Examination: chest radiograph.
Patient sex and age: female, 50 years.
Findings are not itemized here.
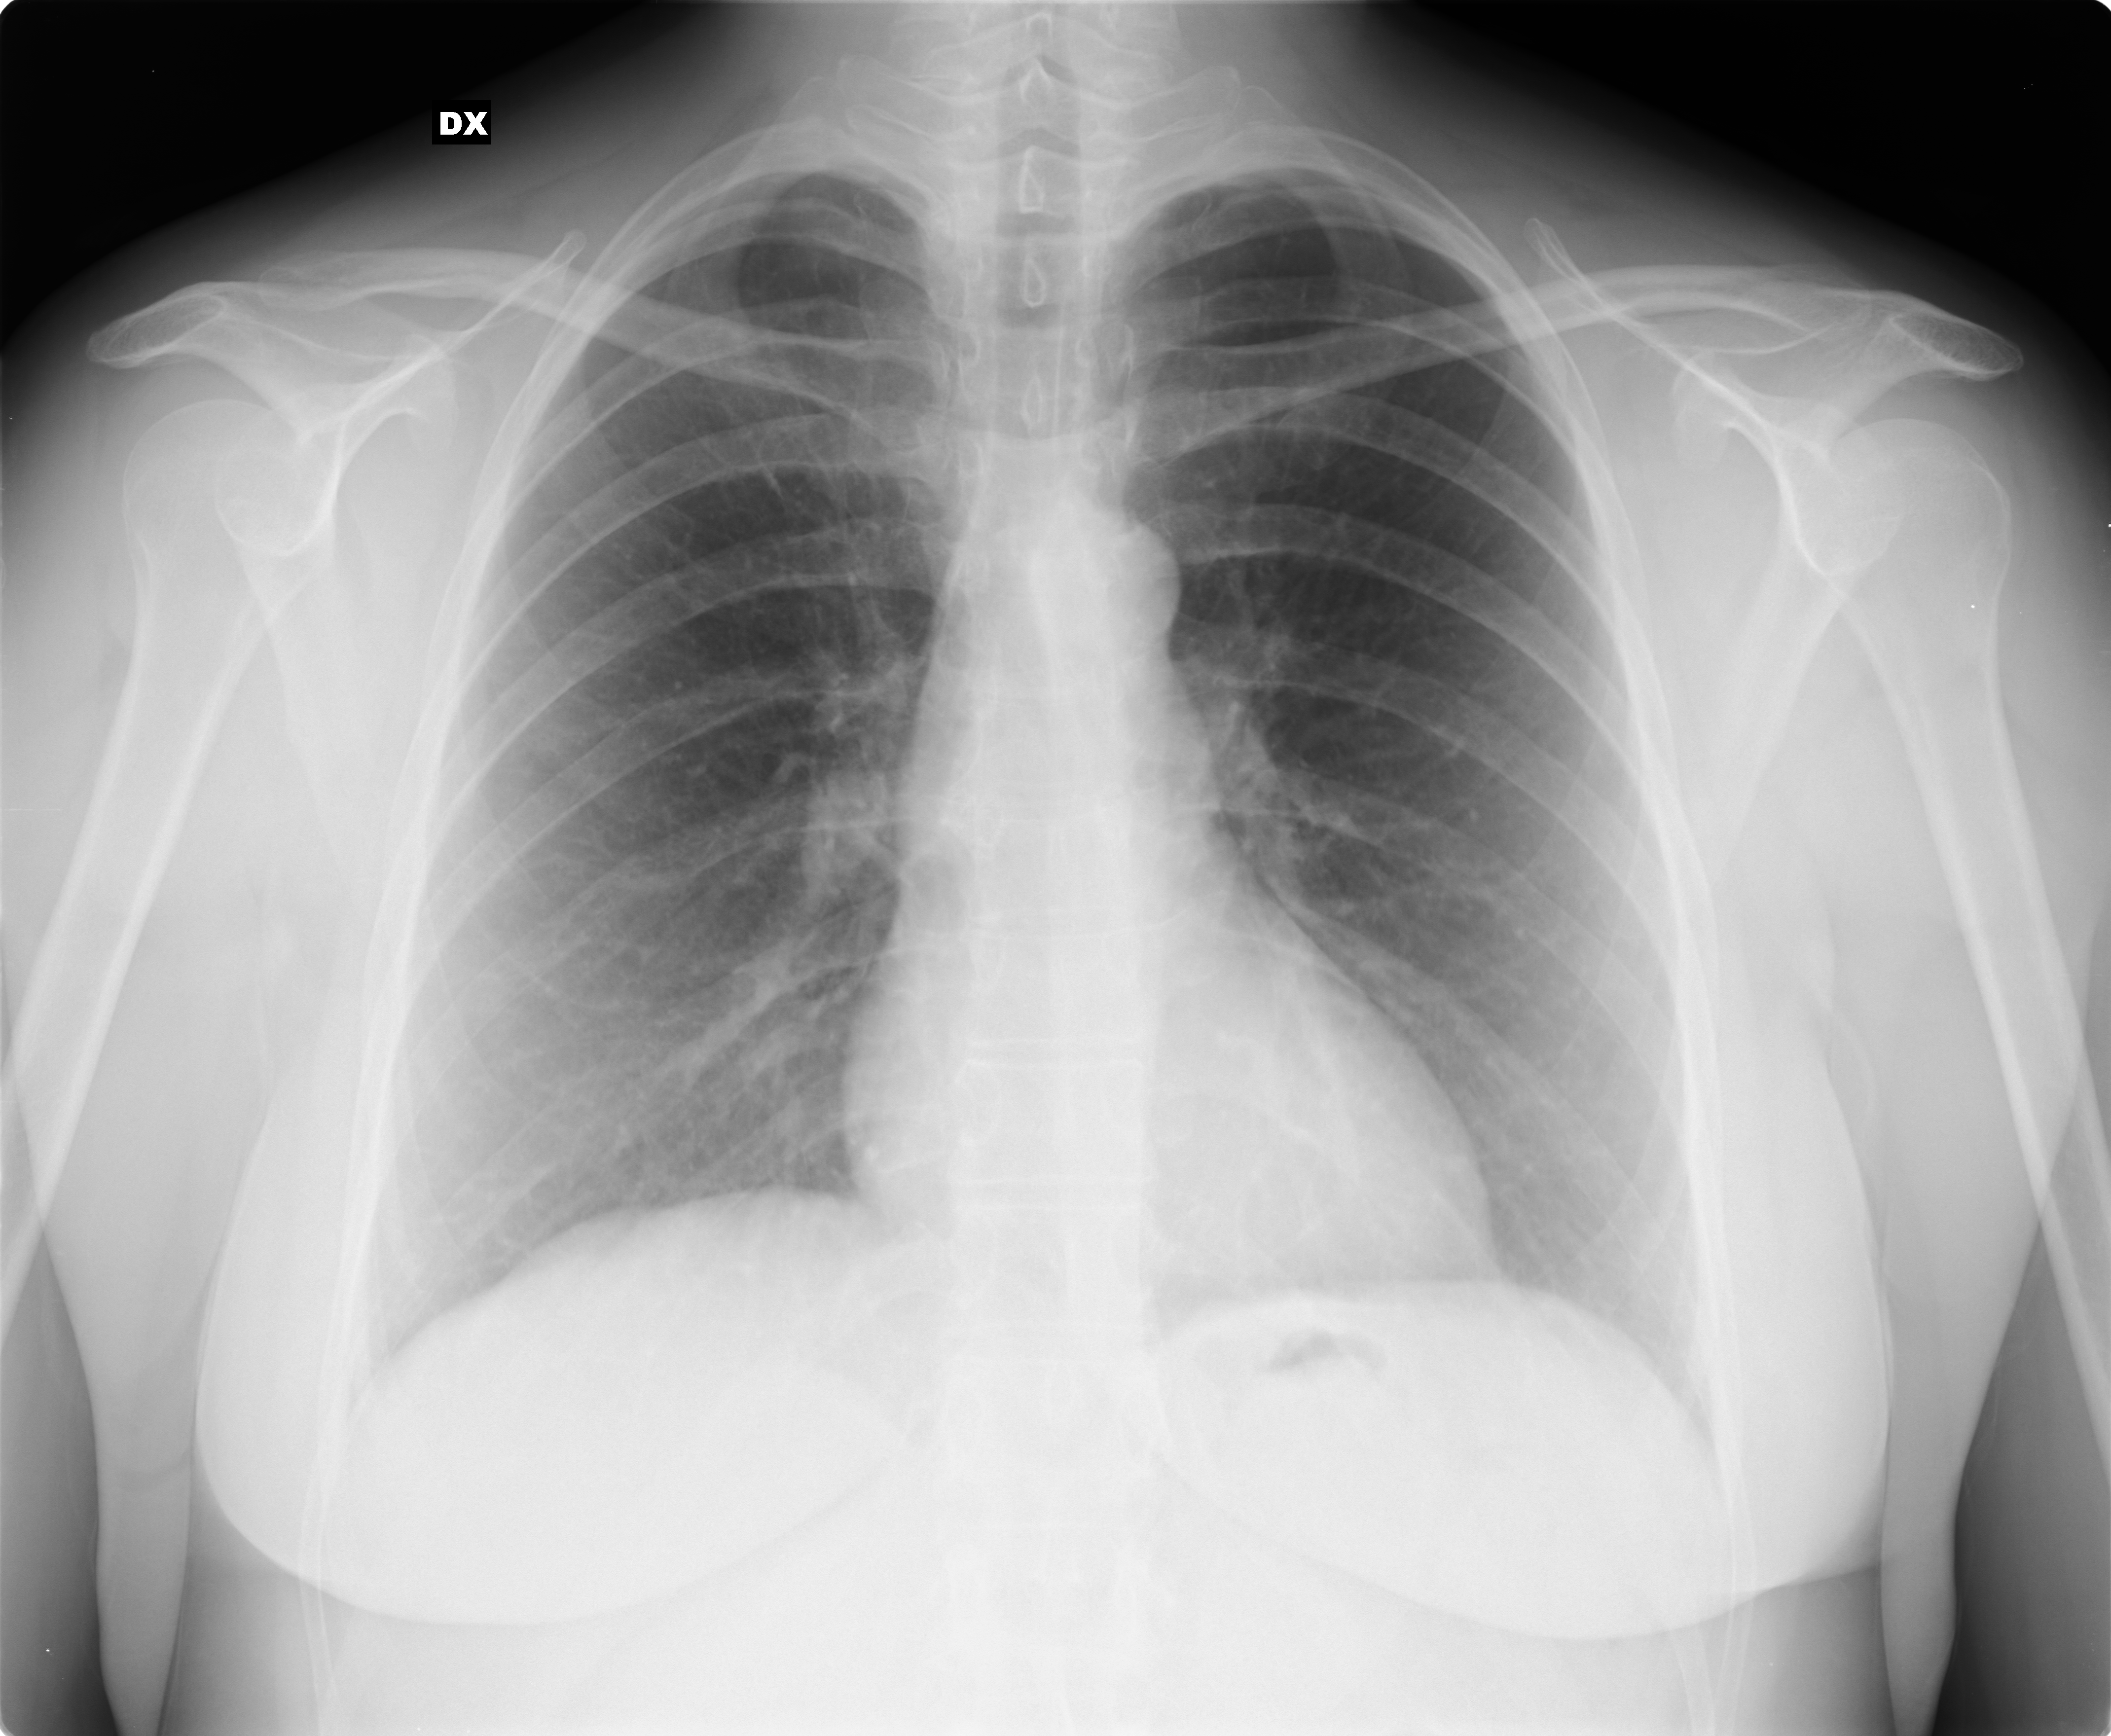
A nasopharyngeal swab did not detect SARS-CoV-2 in this patient.
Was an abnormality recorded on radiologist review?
No. Review by radiologists found no apparent lung pathology.